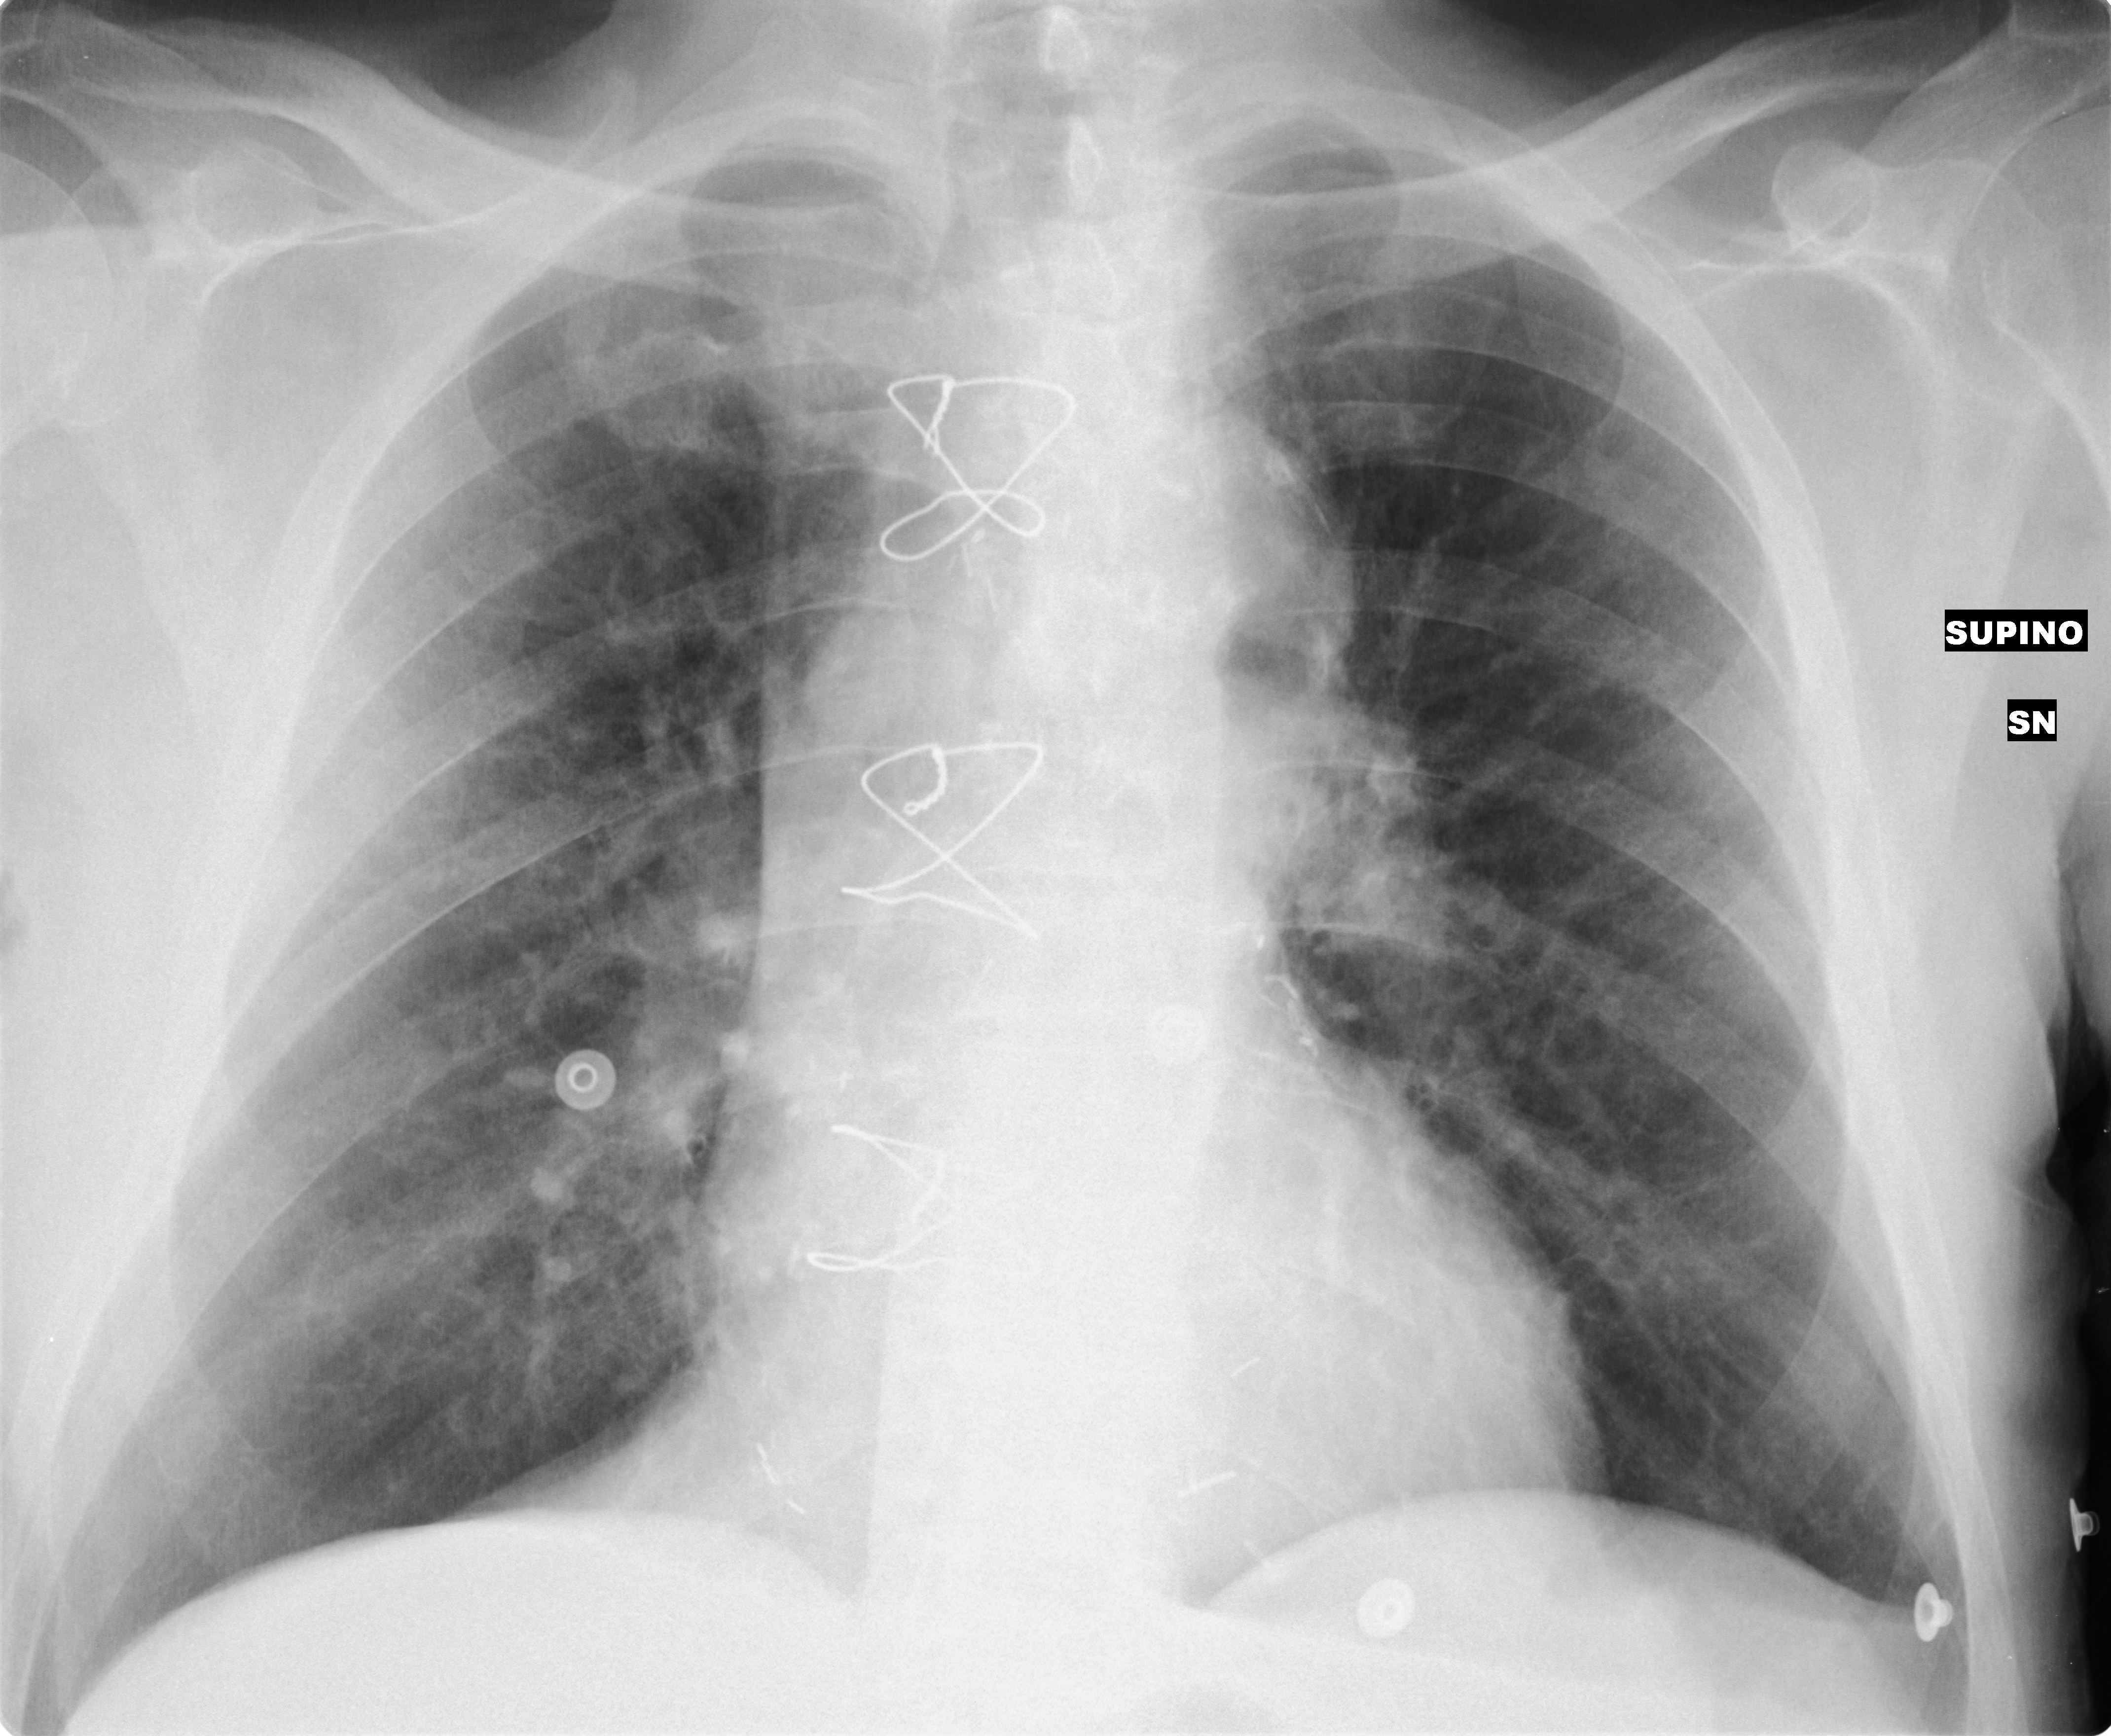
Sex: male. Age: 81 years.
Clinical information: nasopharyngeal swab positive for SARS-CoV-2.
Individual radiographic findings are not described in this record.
Chest X-ray (CXR).
The radiologists saw no apparent lung abnormality.